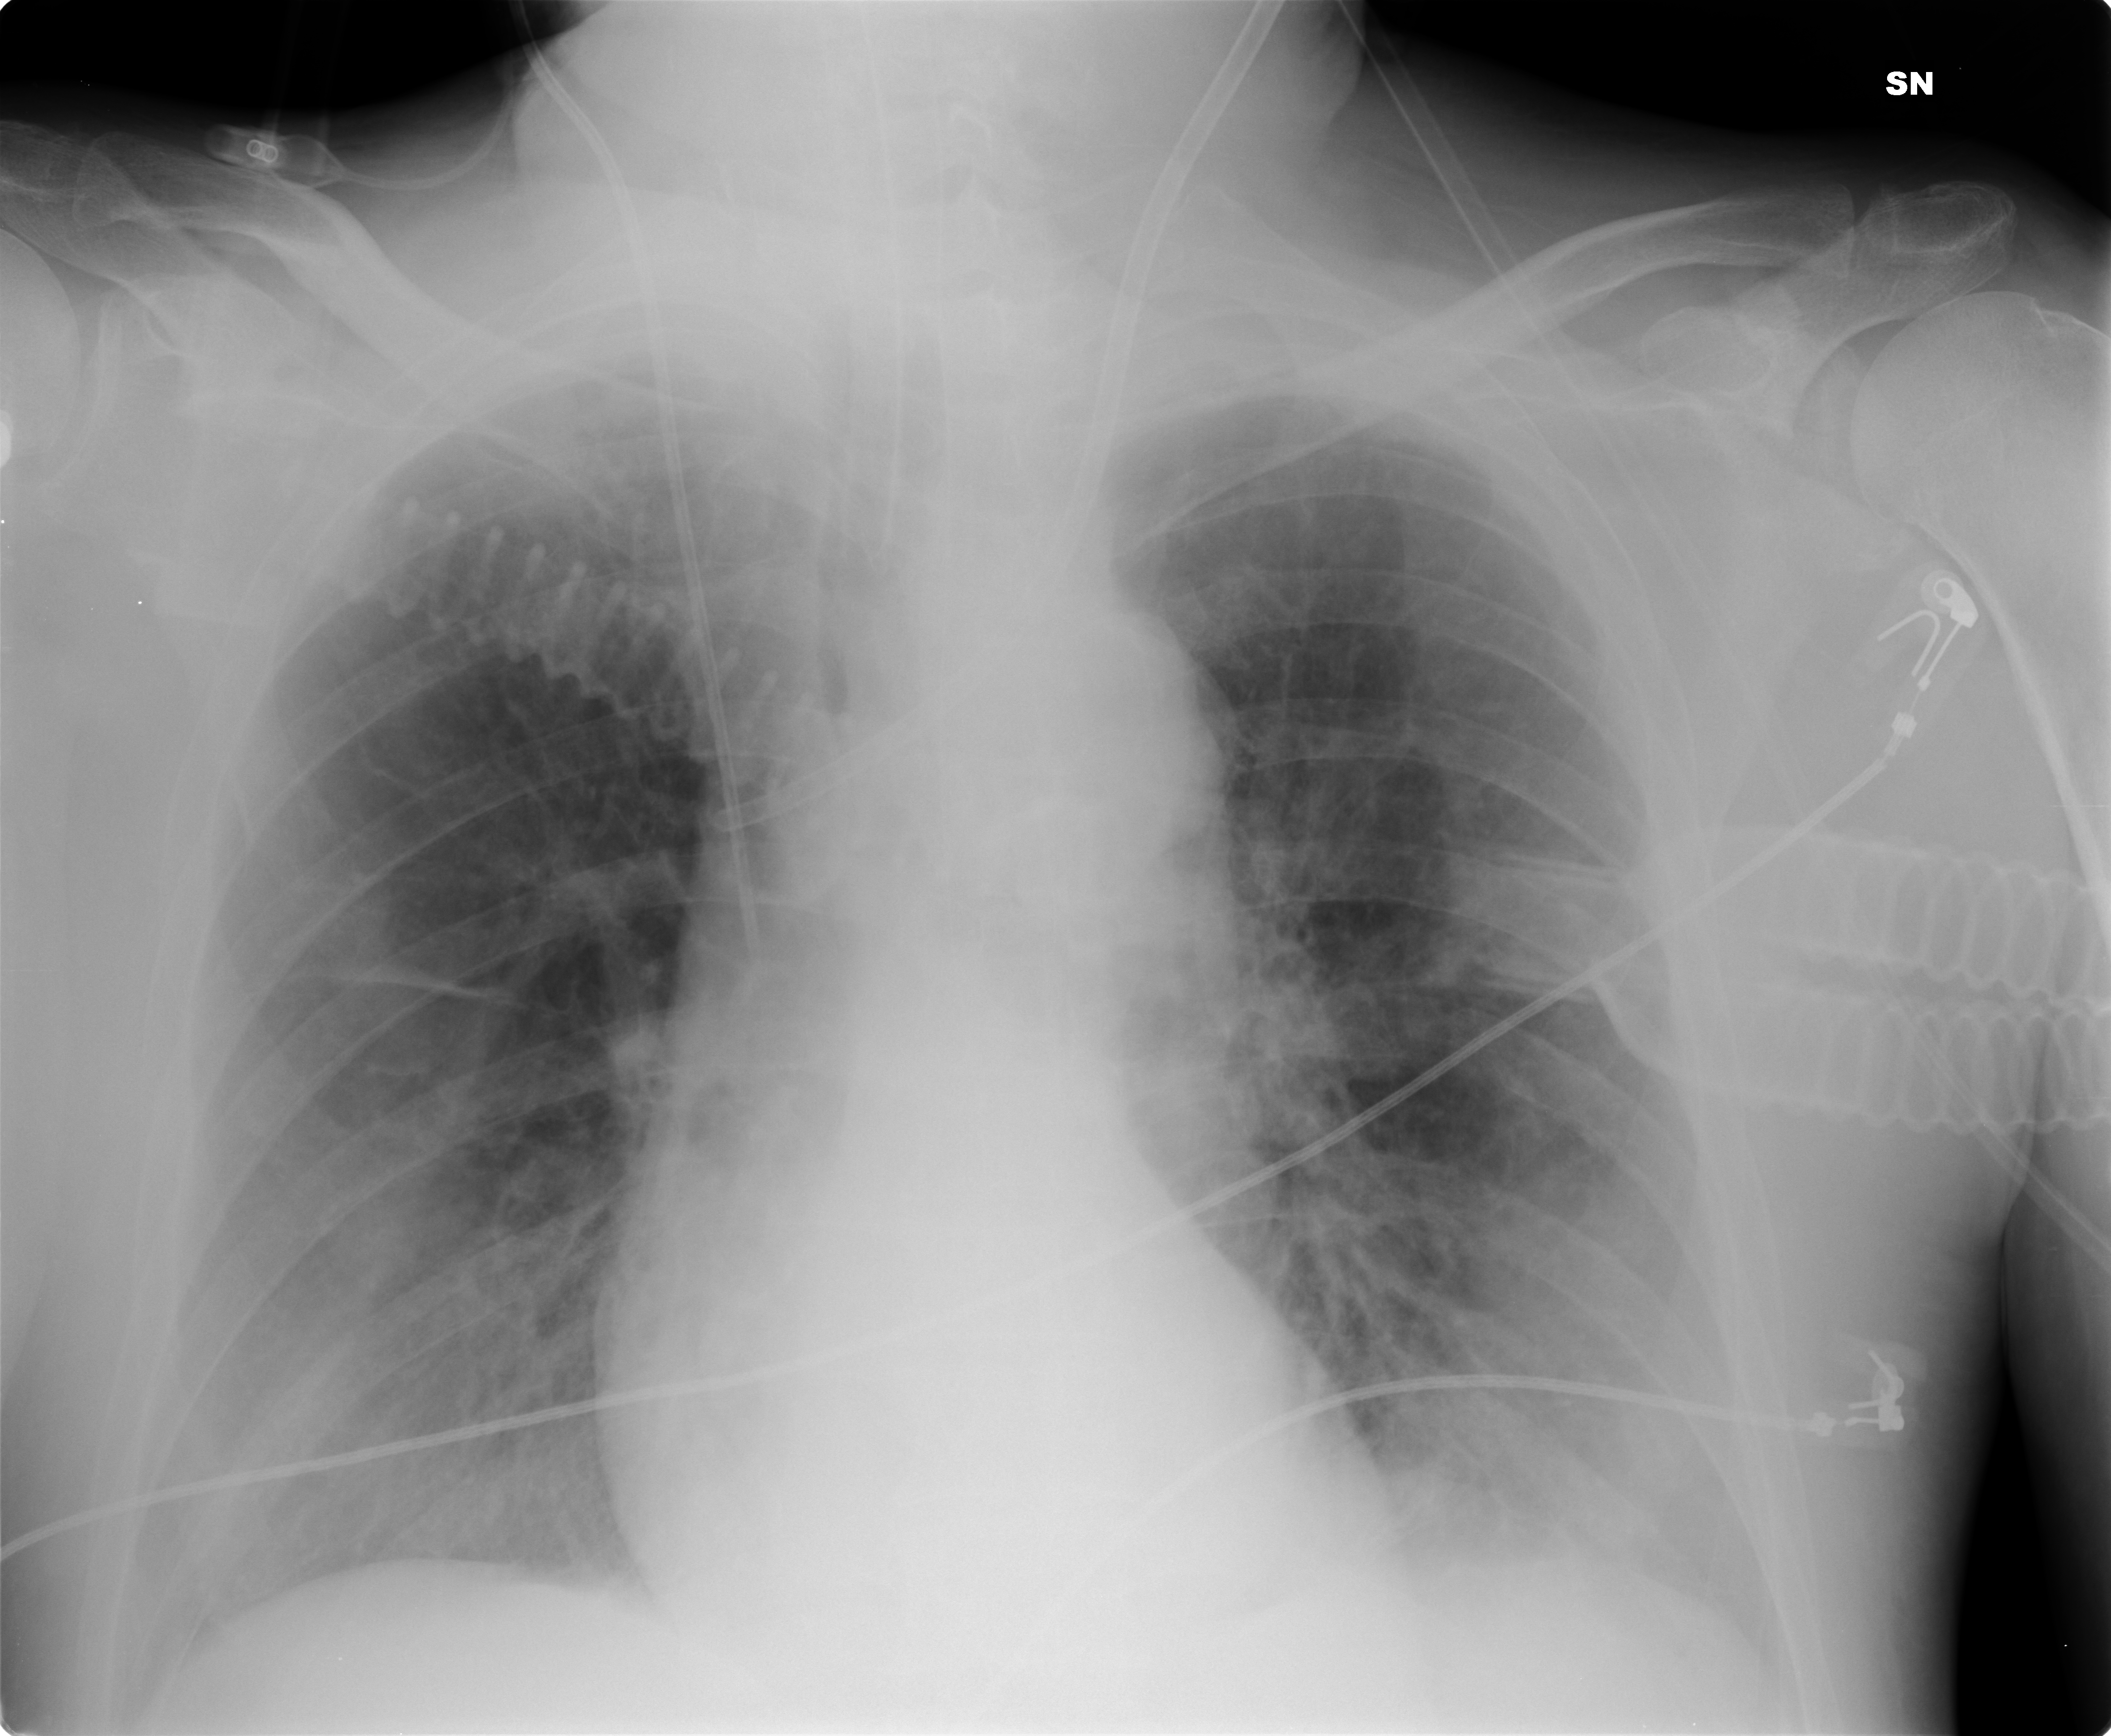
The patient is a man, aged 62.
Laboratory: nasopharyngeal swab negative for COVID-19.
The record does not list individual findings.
Examination: chest radiograph.
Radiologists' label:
No apparent lung abnormality.